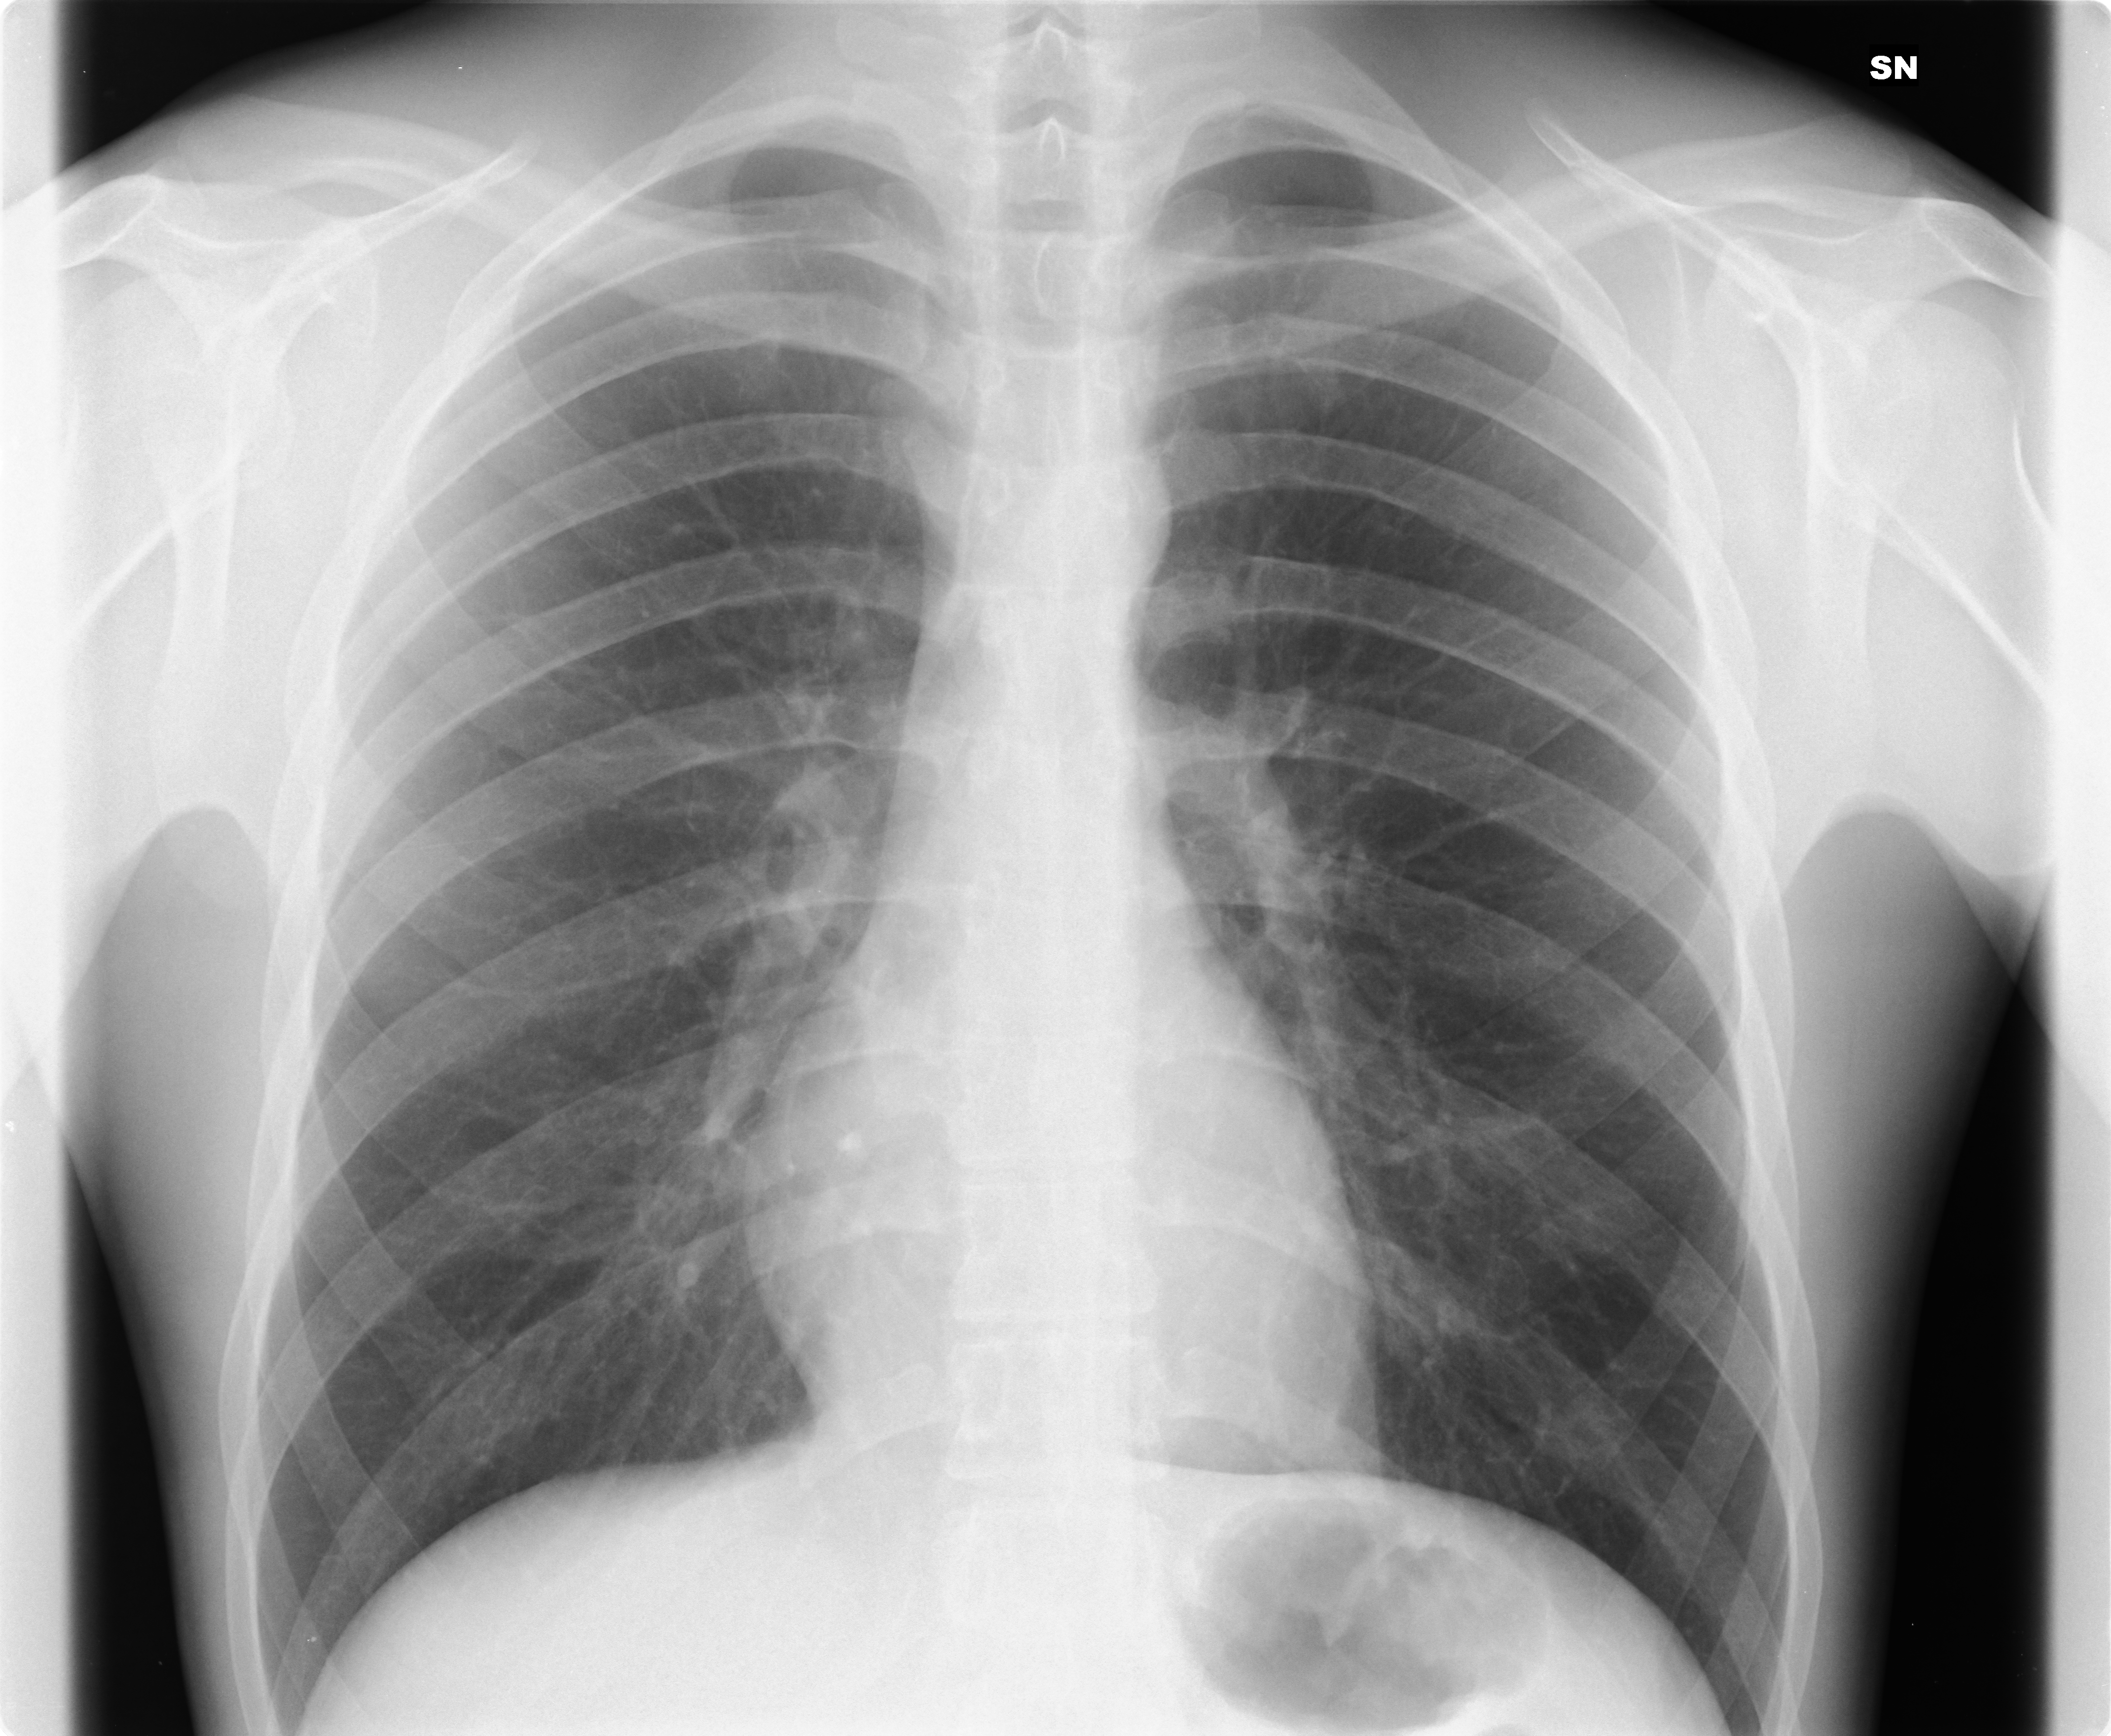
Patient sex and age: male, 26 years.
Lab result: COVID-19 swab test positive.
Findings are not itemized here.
This is a radiograph of the chest.
Radiologists recorded no apparent lung abnormality.